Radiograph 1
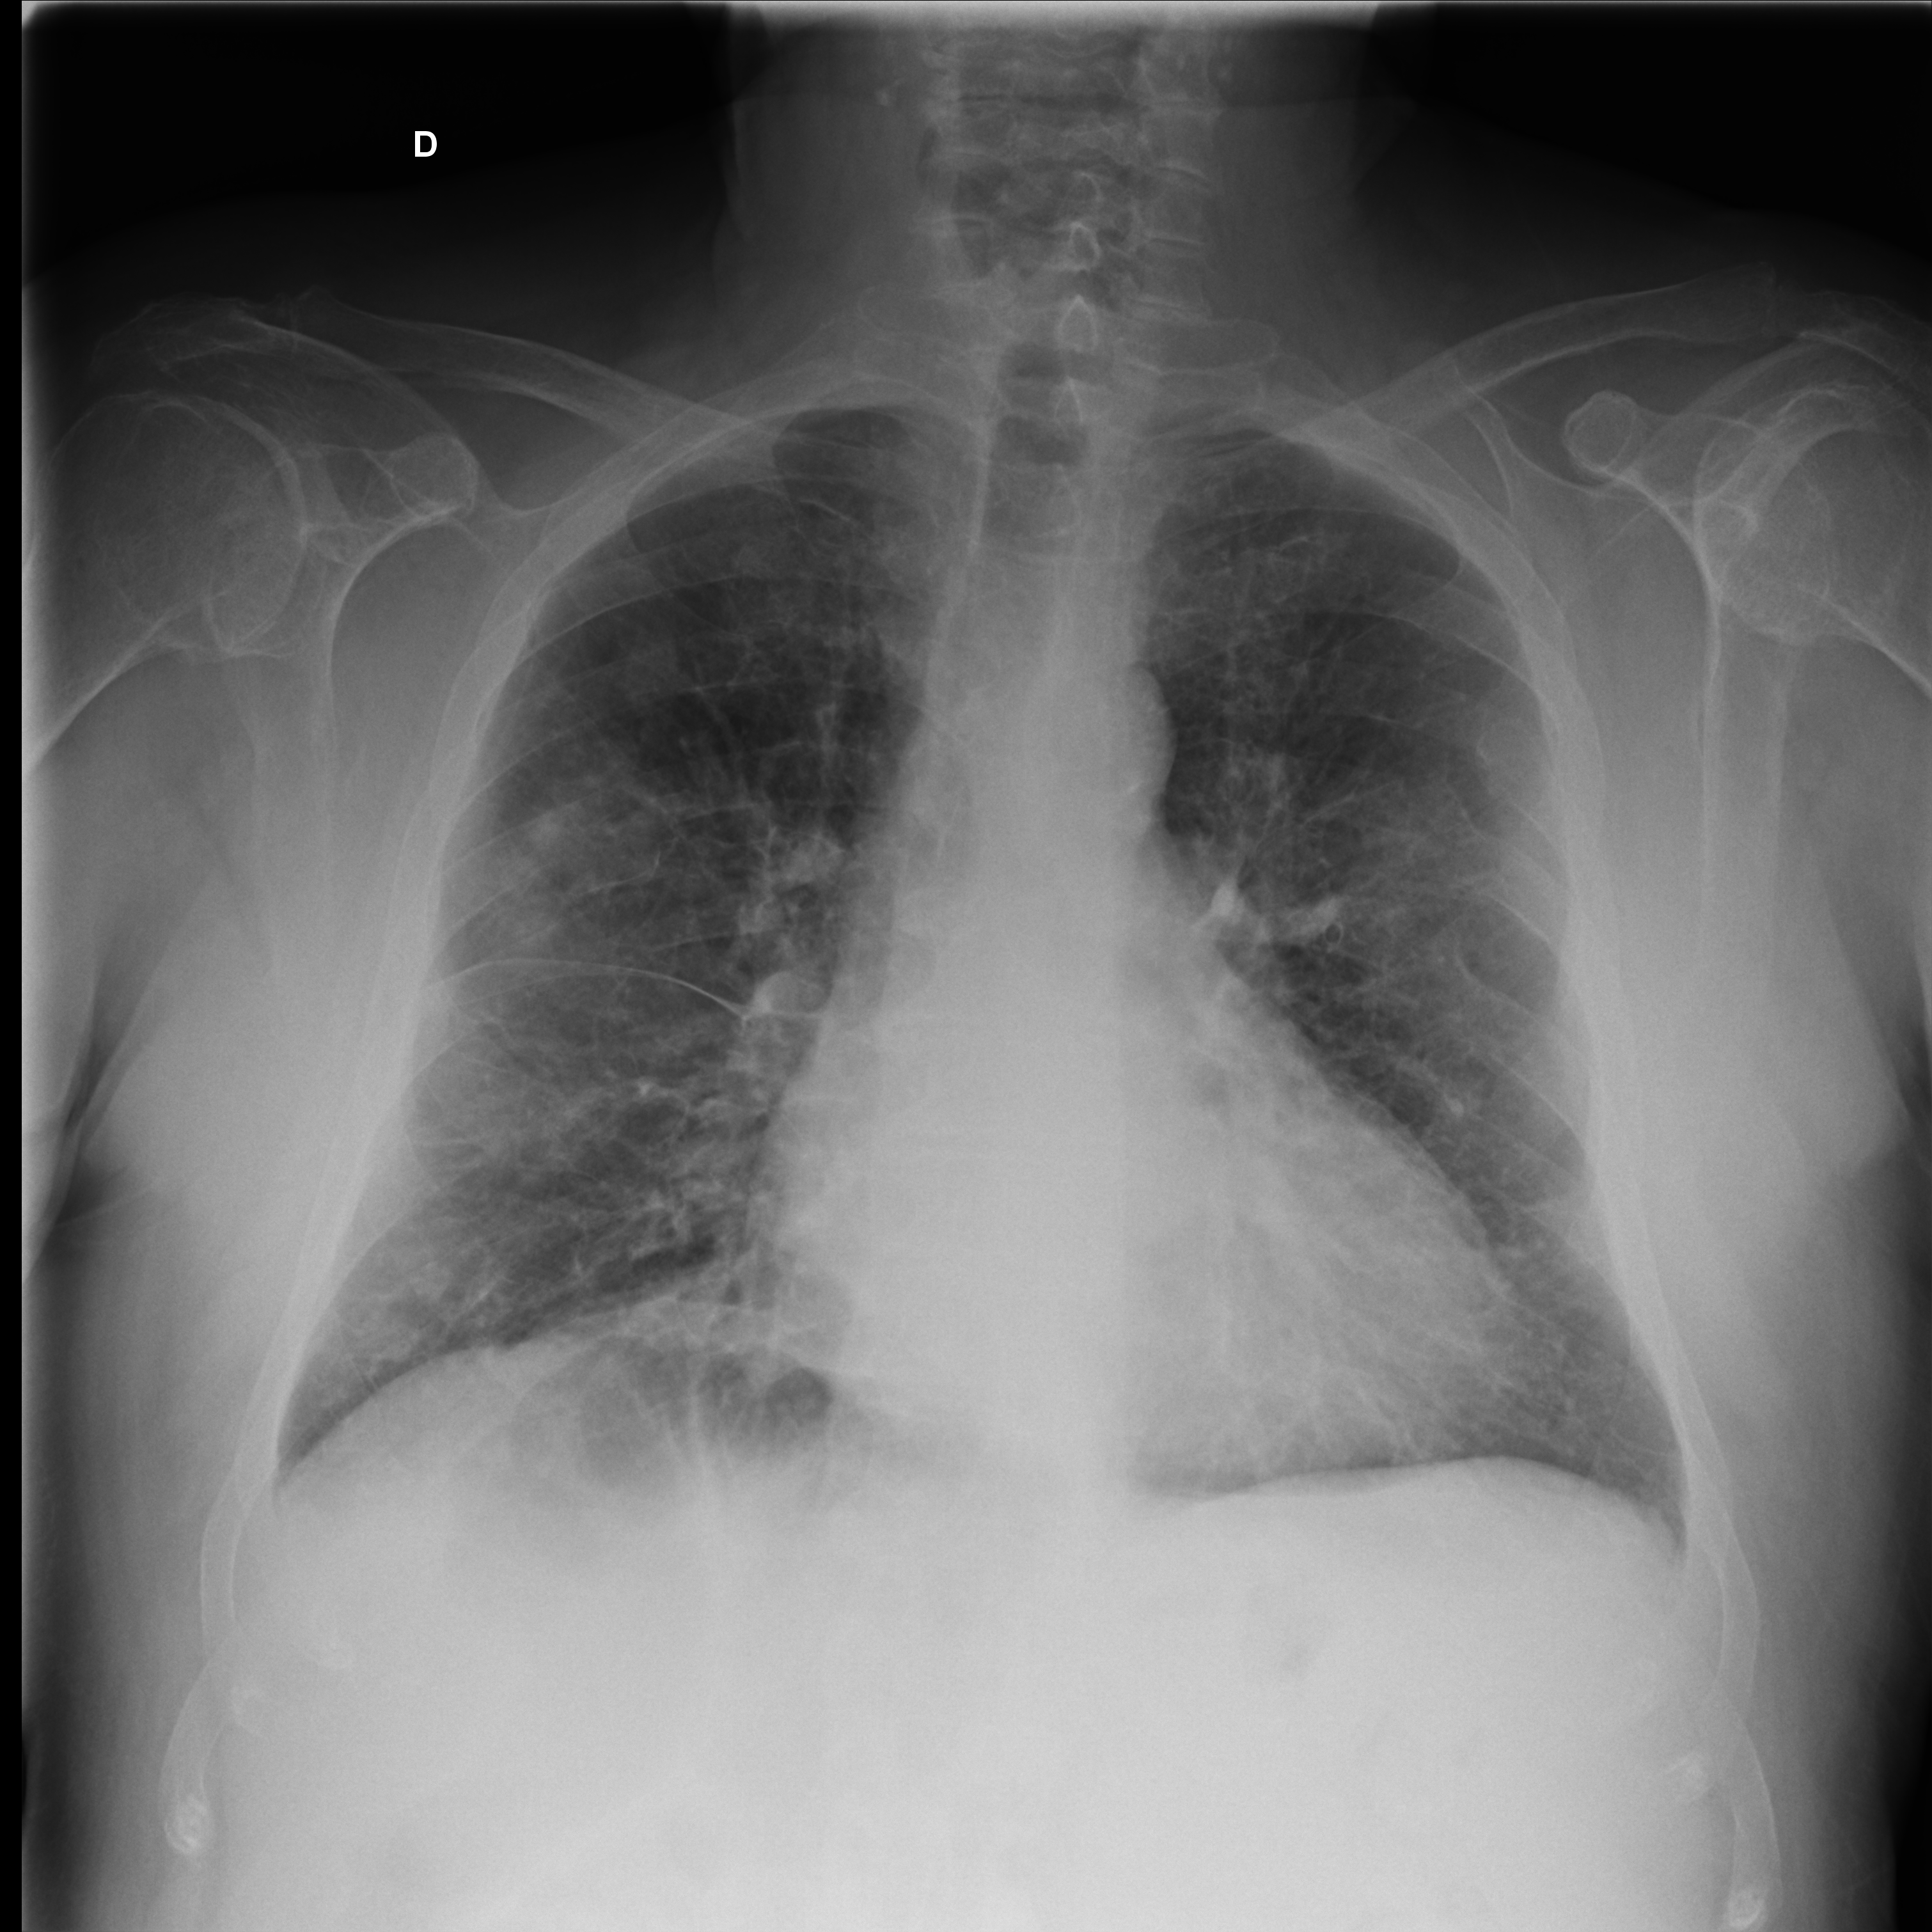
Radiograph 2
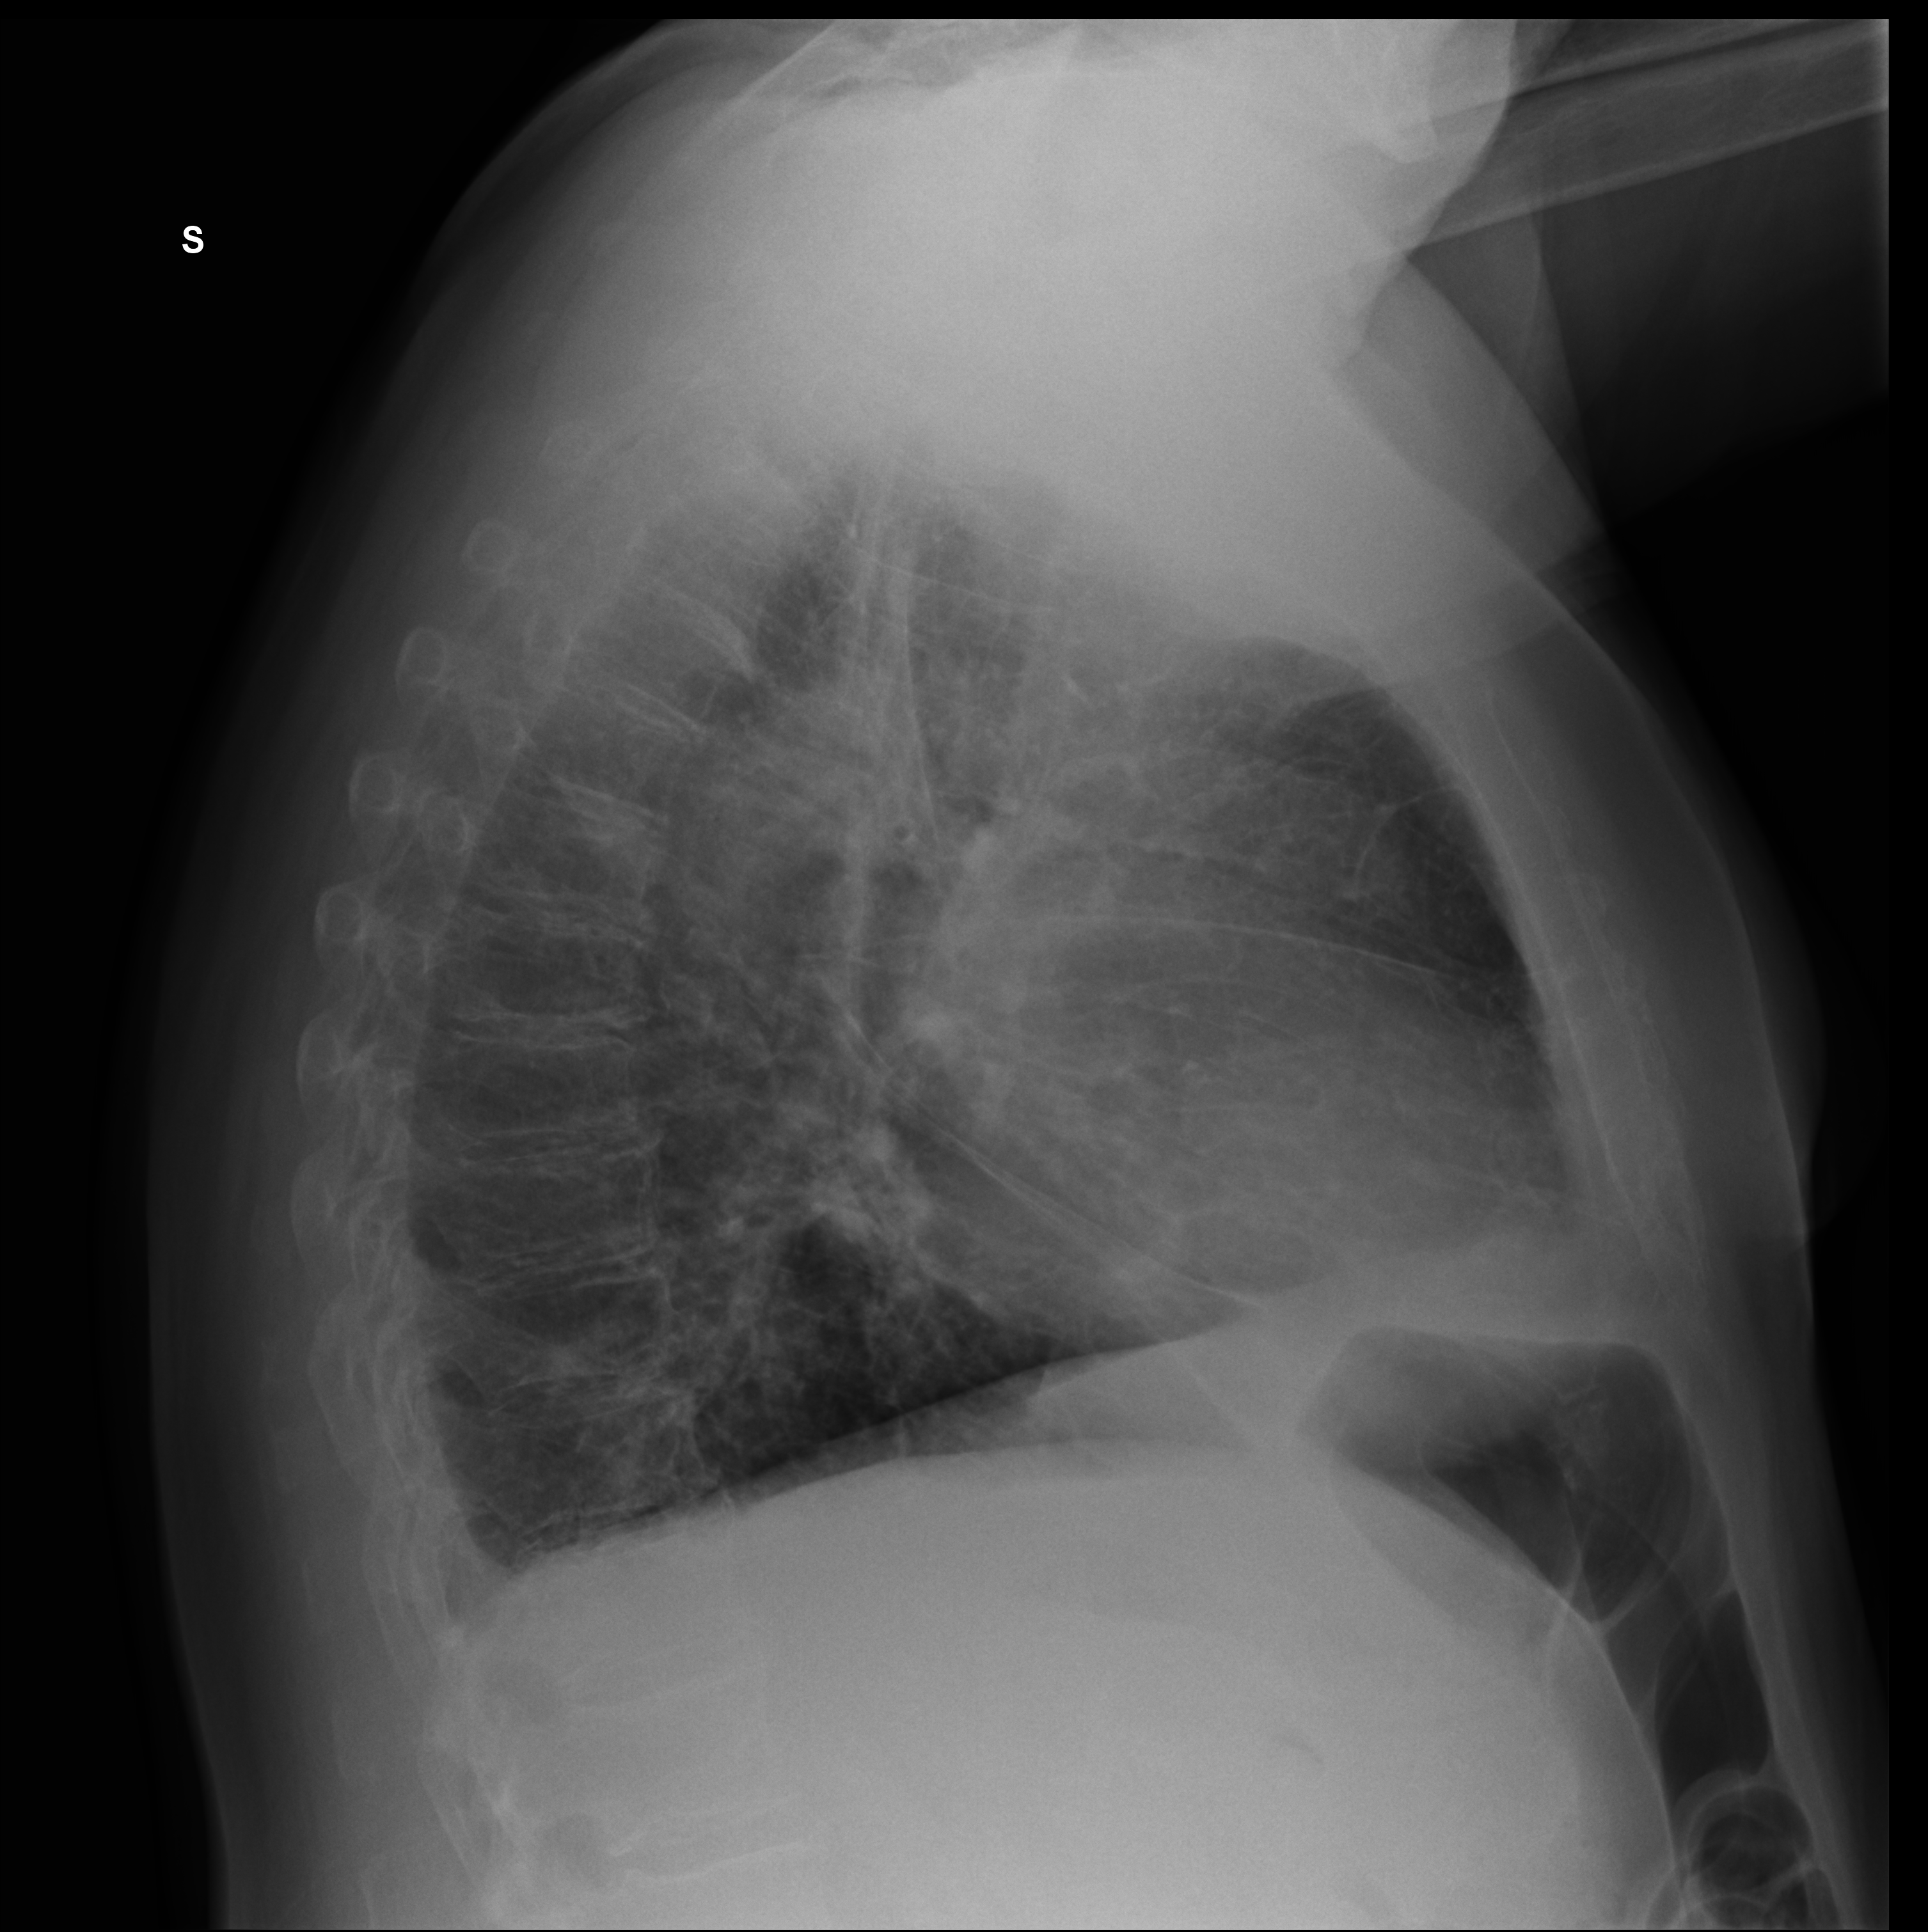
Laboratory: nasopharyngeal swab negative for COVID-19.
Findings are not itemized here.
Examination: chest X-ray
Projection: PA (Radiograph 1), lateral (Radiograph 2)
Recorded assessment: abnormal (finding recorded)